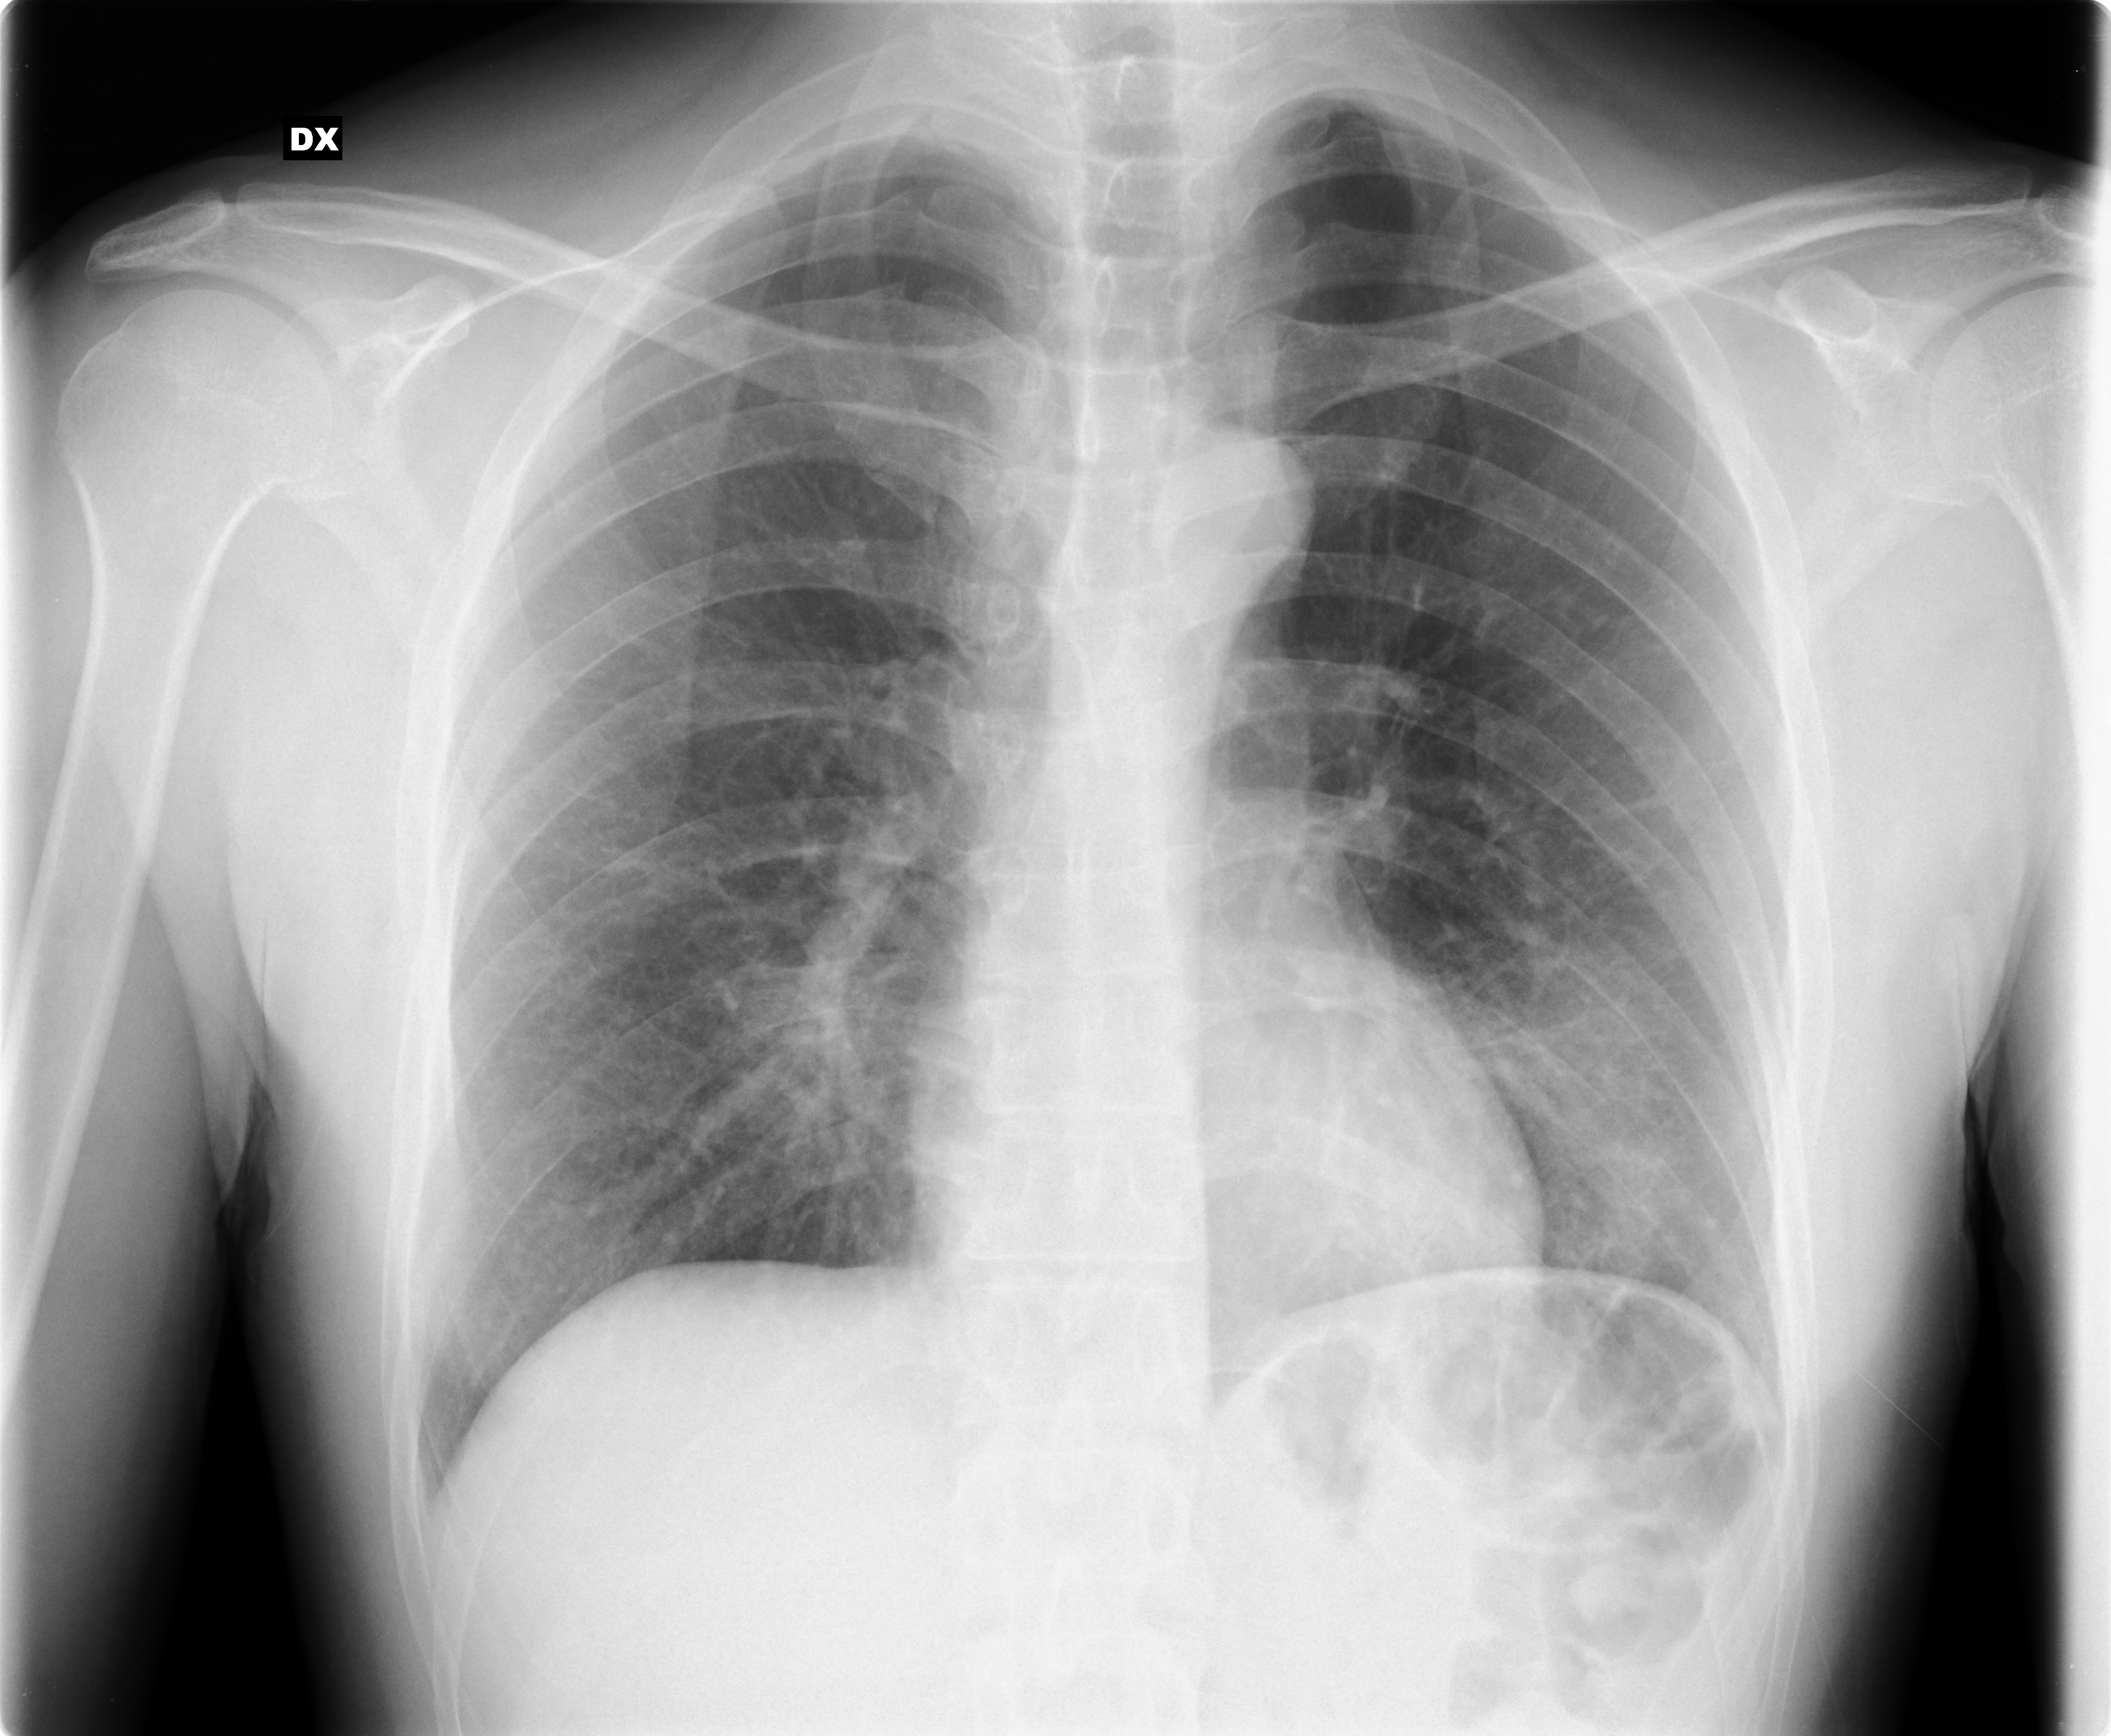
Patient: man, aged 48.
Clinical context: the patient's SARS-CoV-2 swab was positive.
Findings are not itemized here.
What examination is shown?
Examination: chest radiograph.
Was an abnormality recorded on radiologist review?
Yes. A radiological abnormality was recorded on review by radiologists.